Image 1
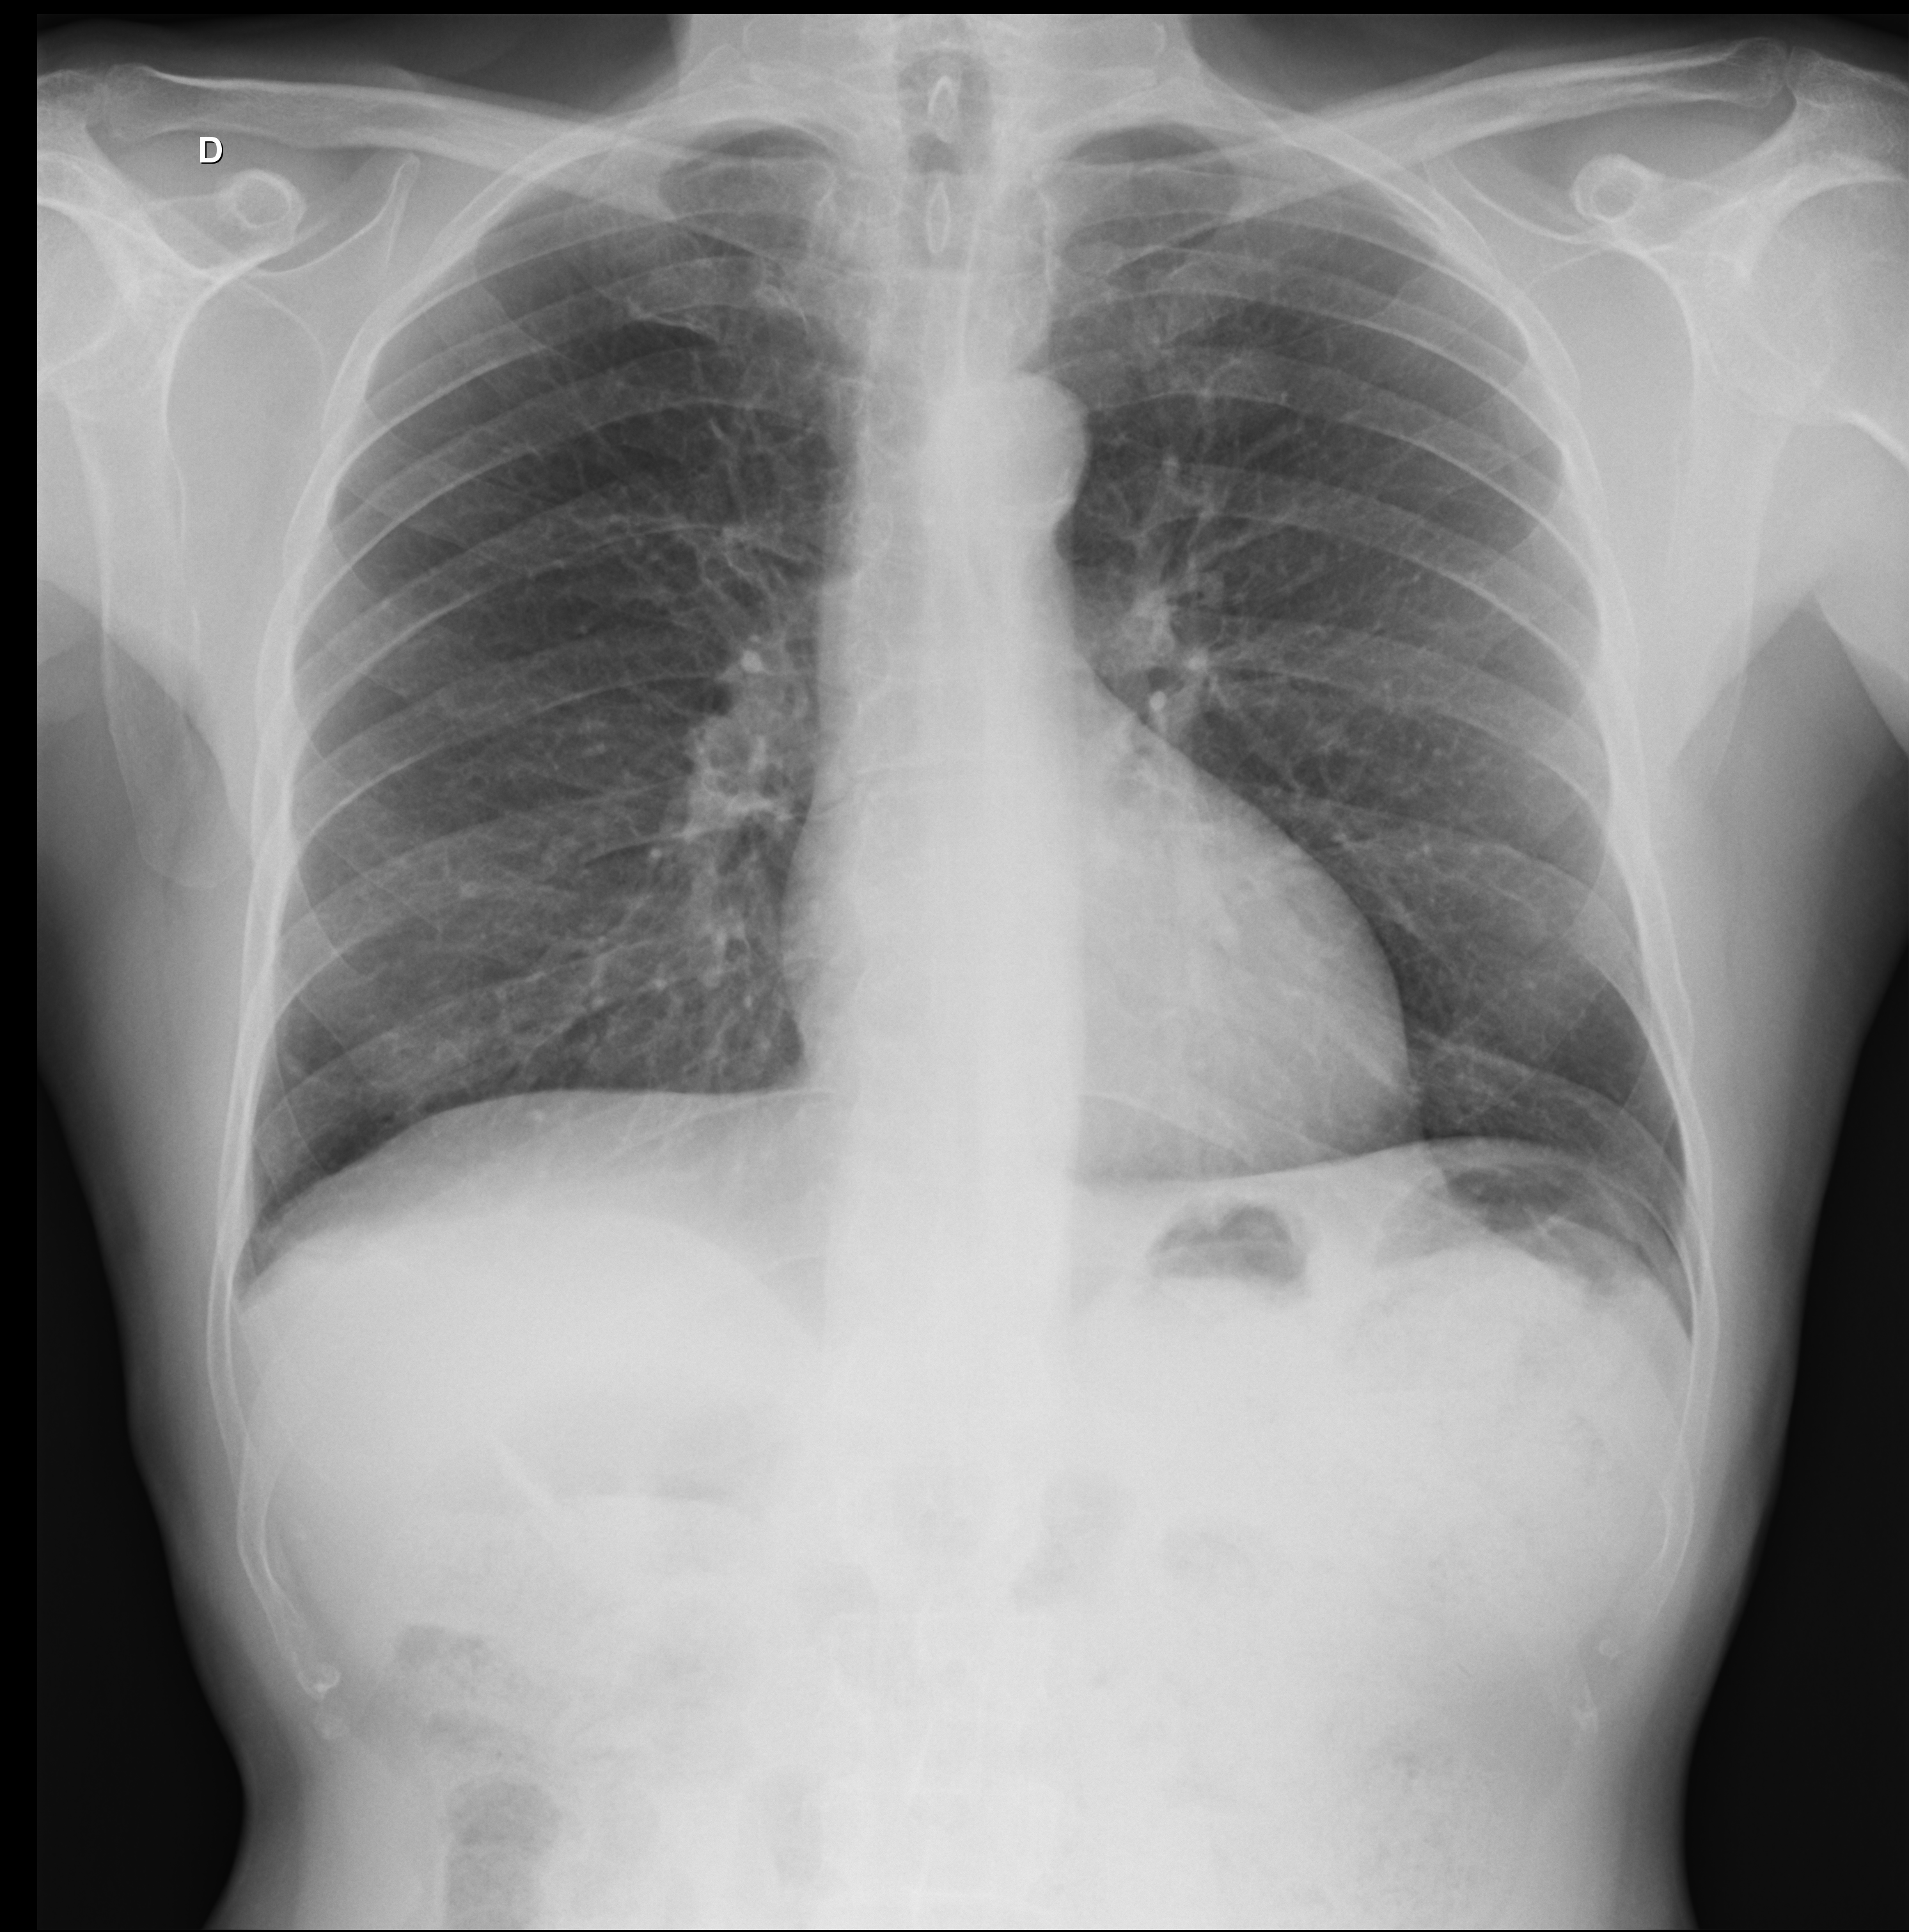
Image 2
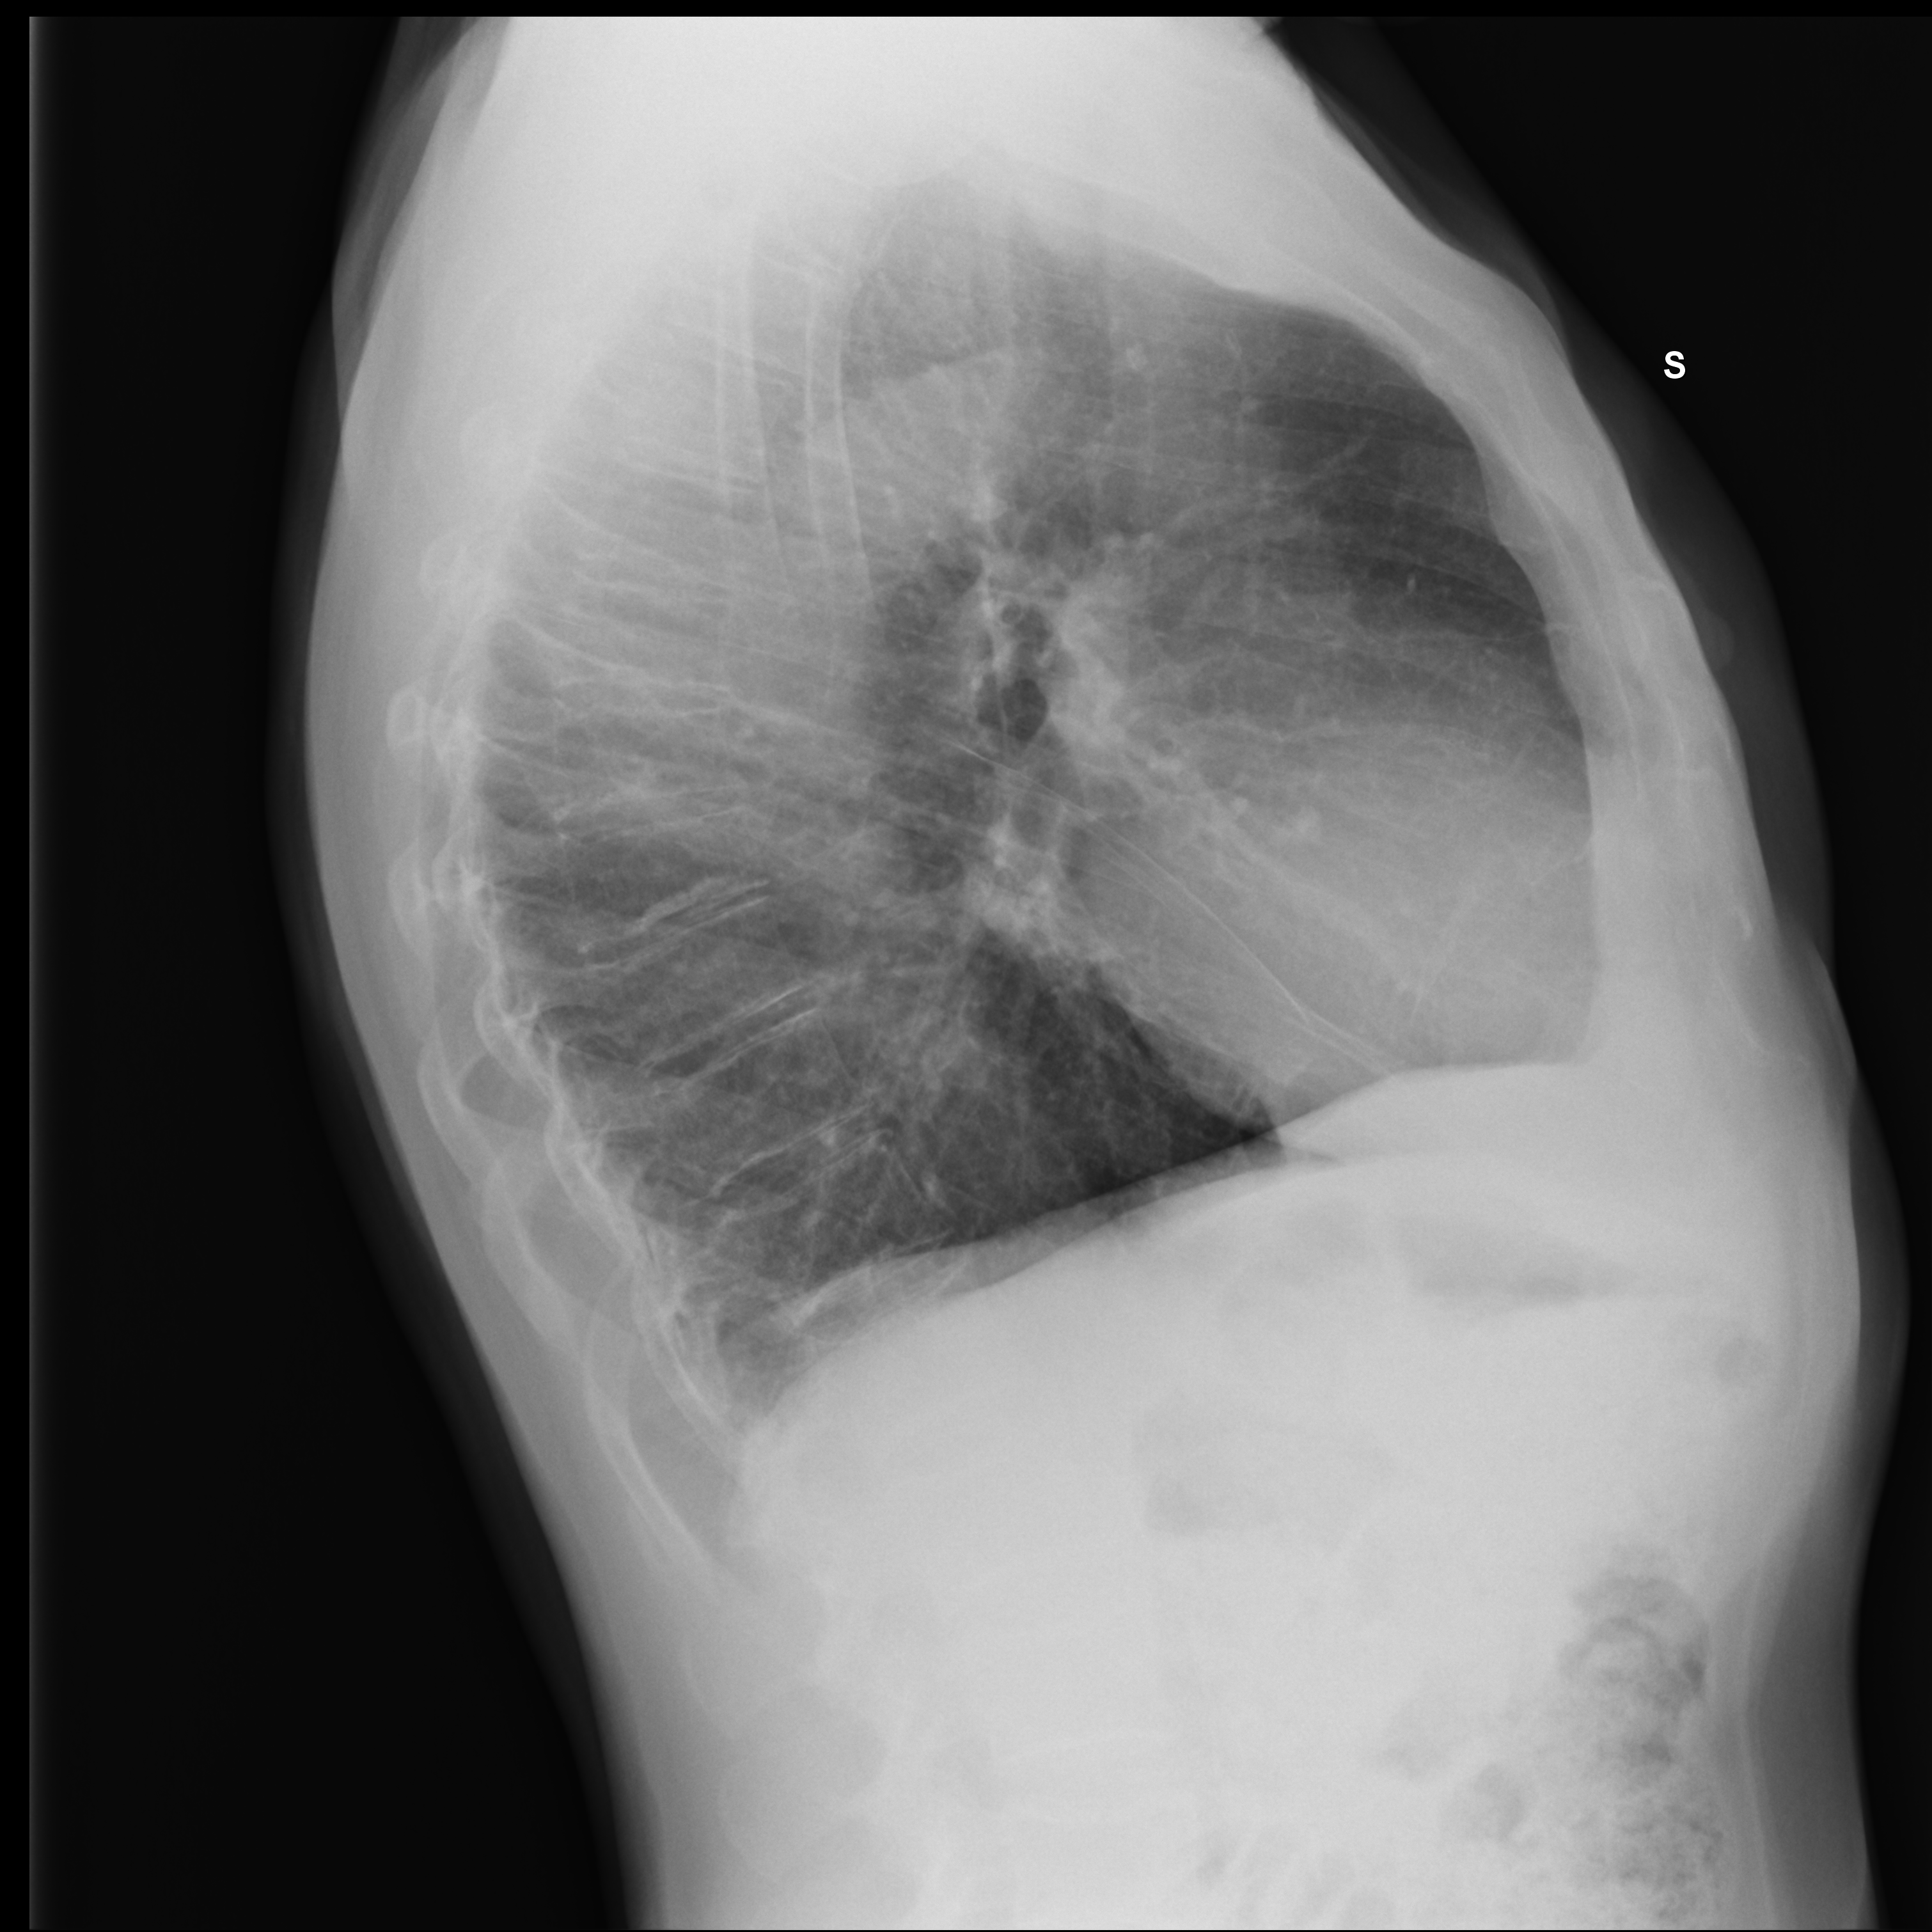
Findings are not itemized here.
Chest X-ray, two images: PA (Image 1), lateral (Image 2).
LABORATORY (SARS-CoV-2, nasopharyngeal swab):
Negative (virus not detected).
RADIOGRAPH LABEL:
No apparent lung abnormality.